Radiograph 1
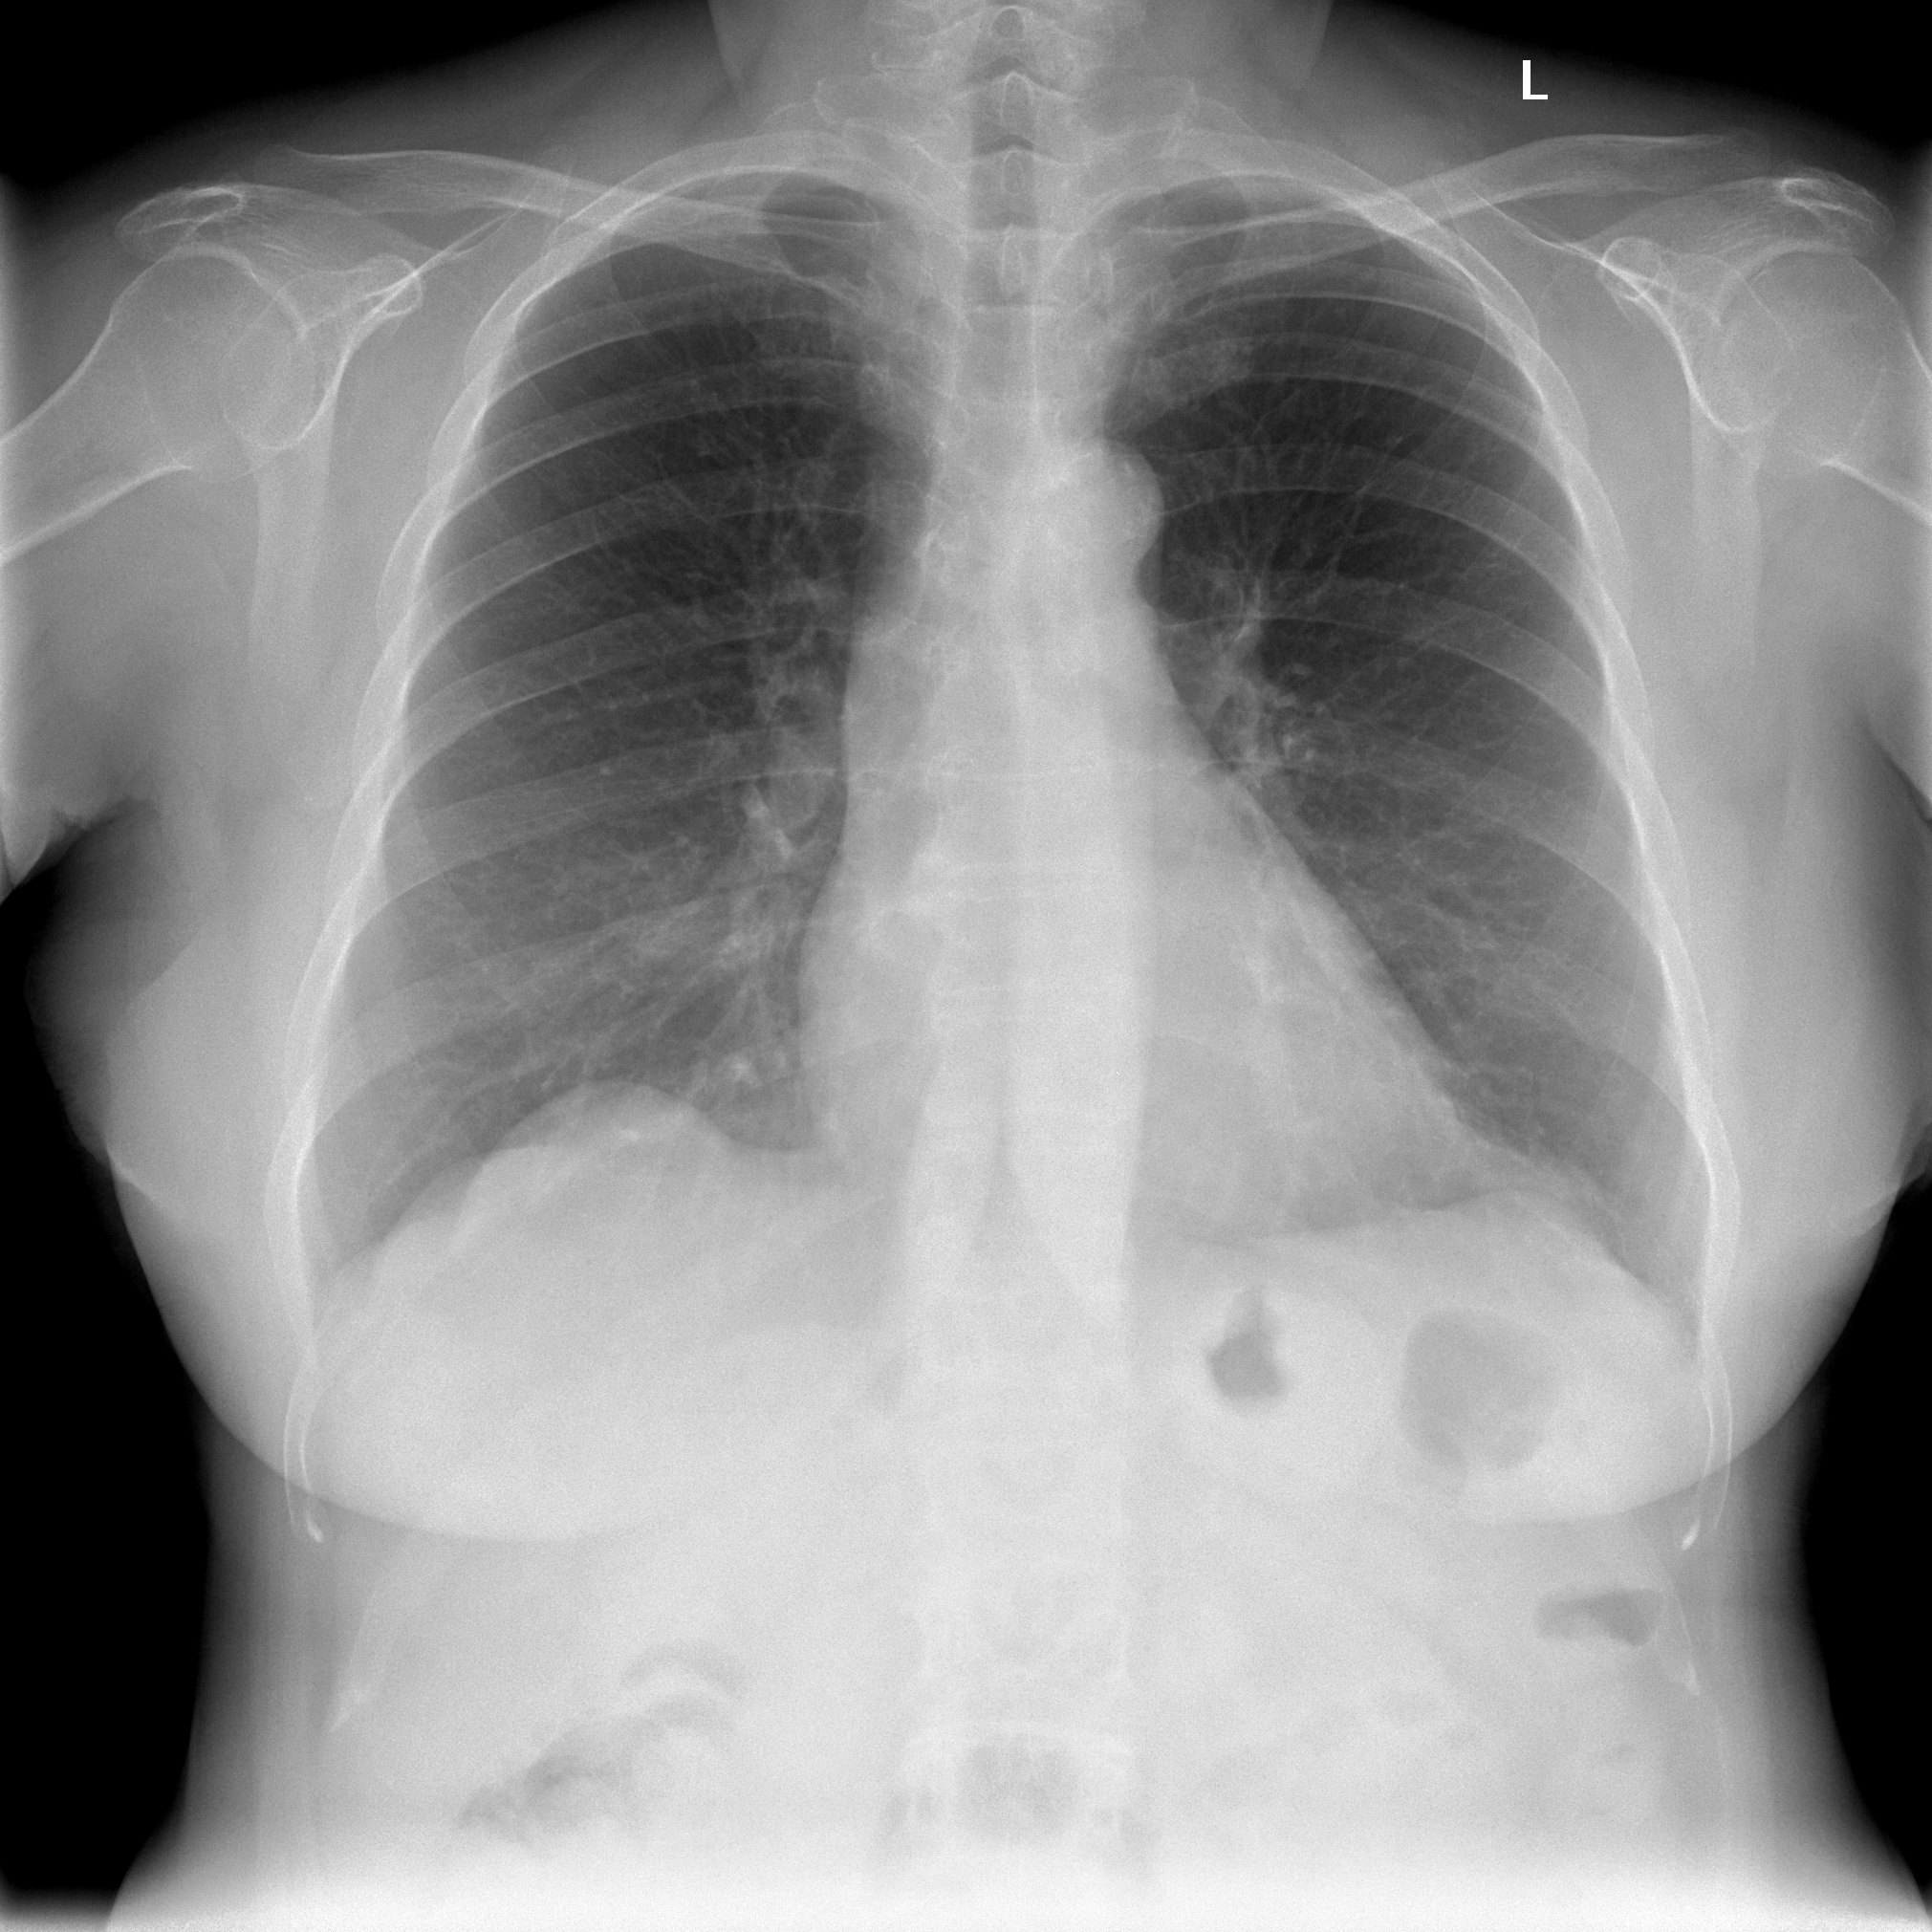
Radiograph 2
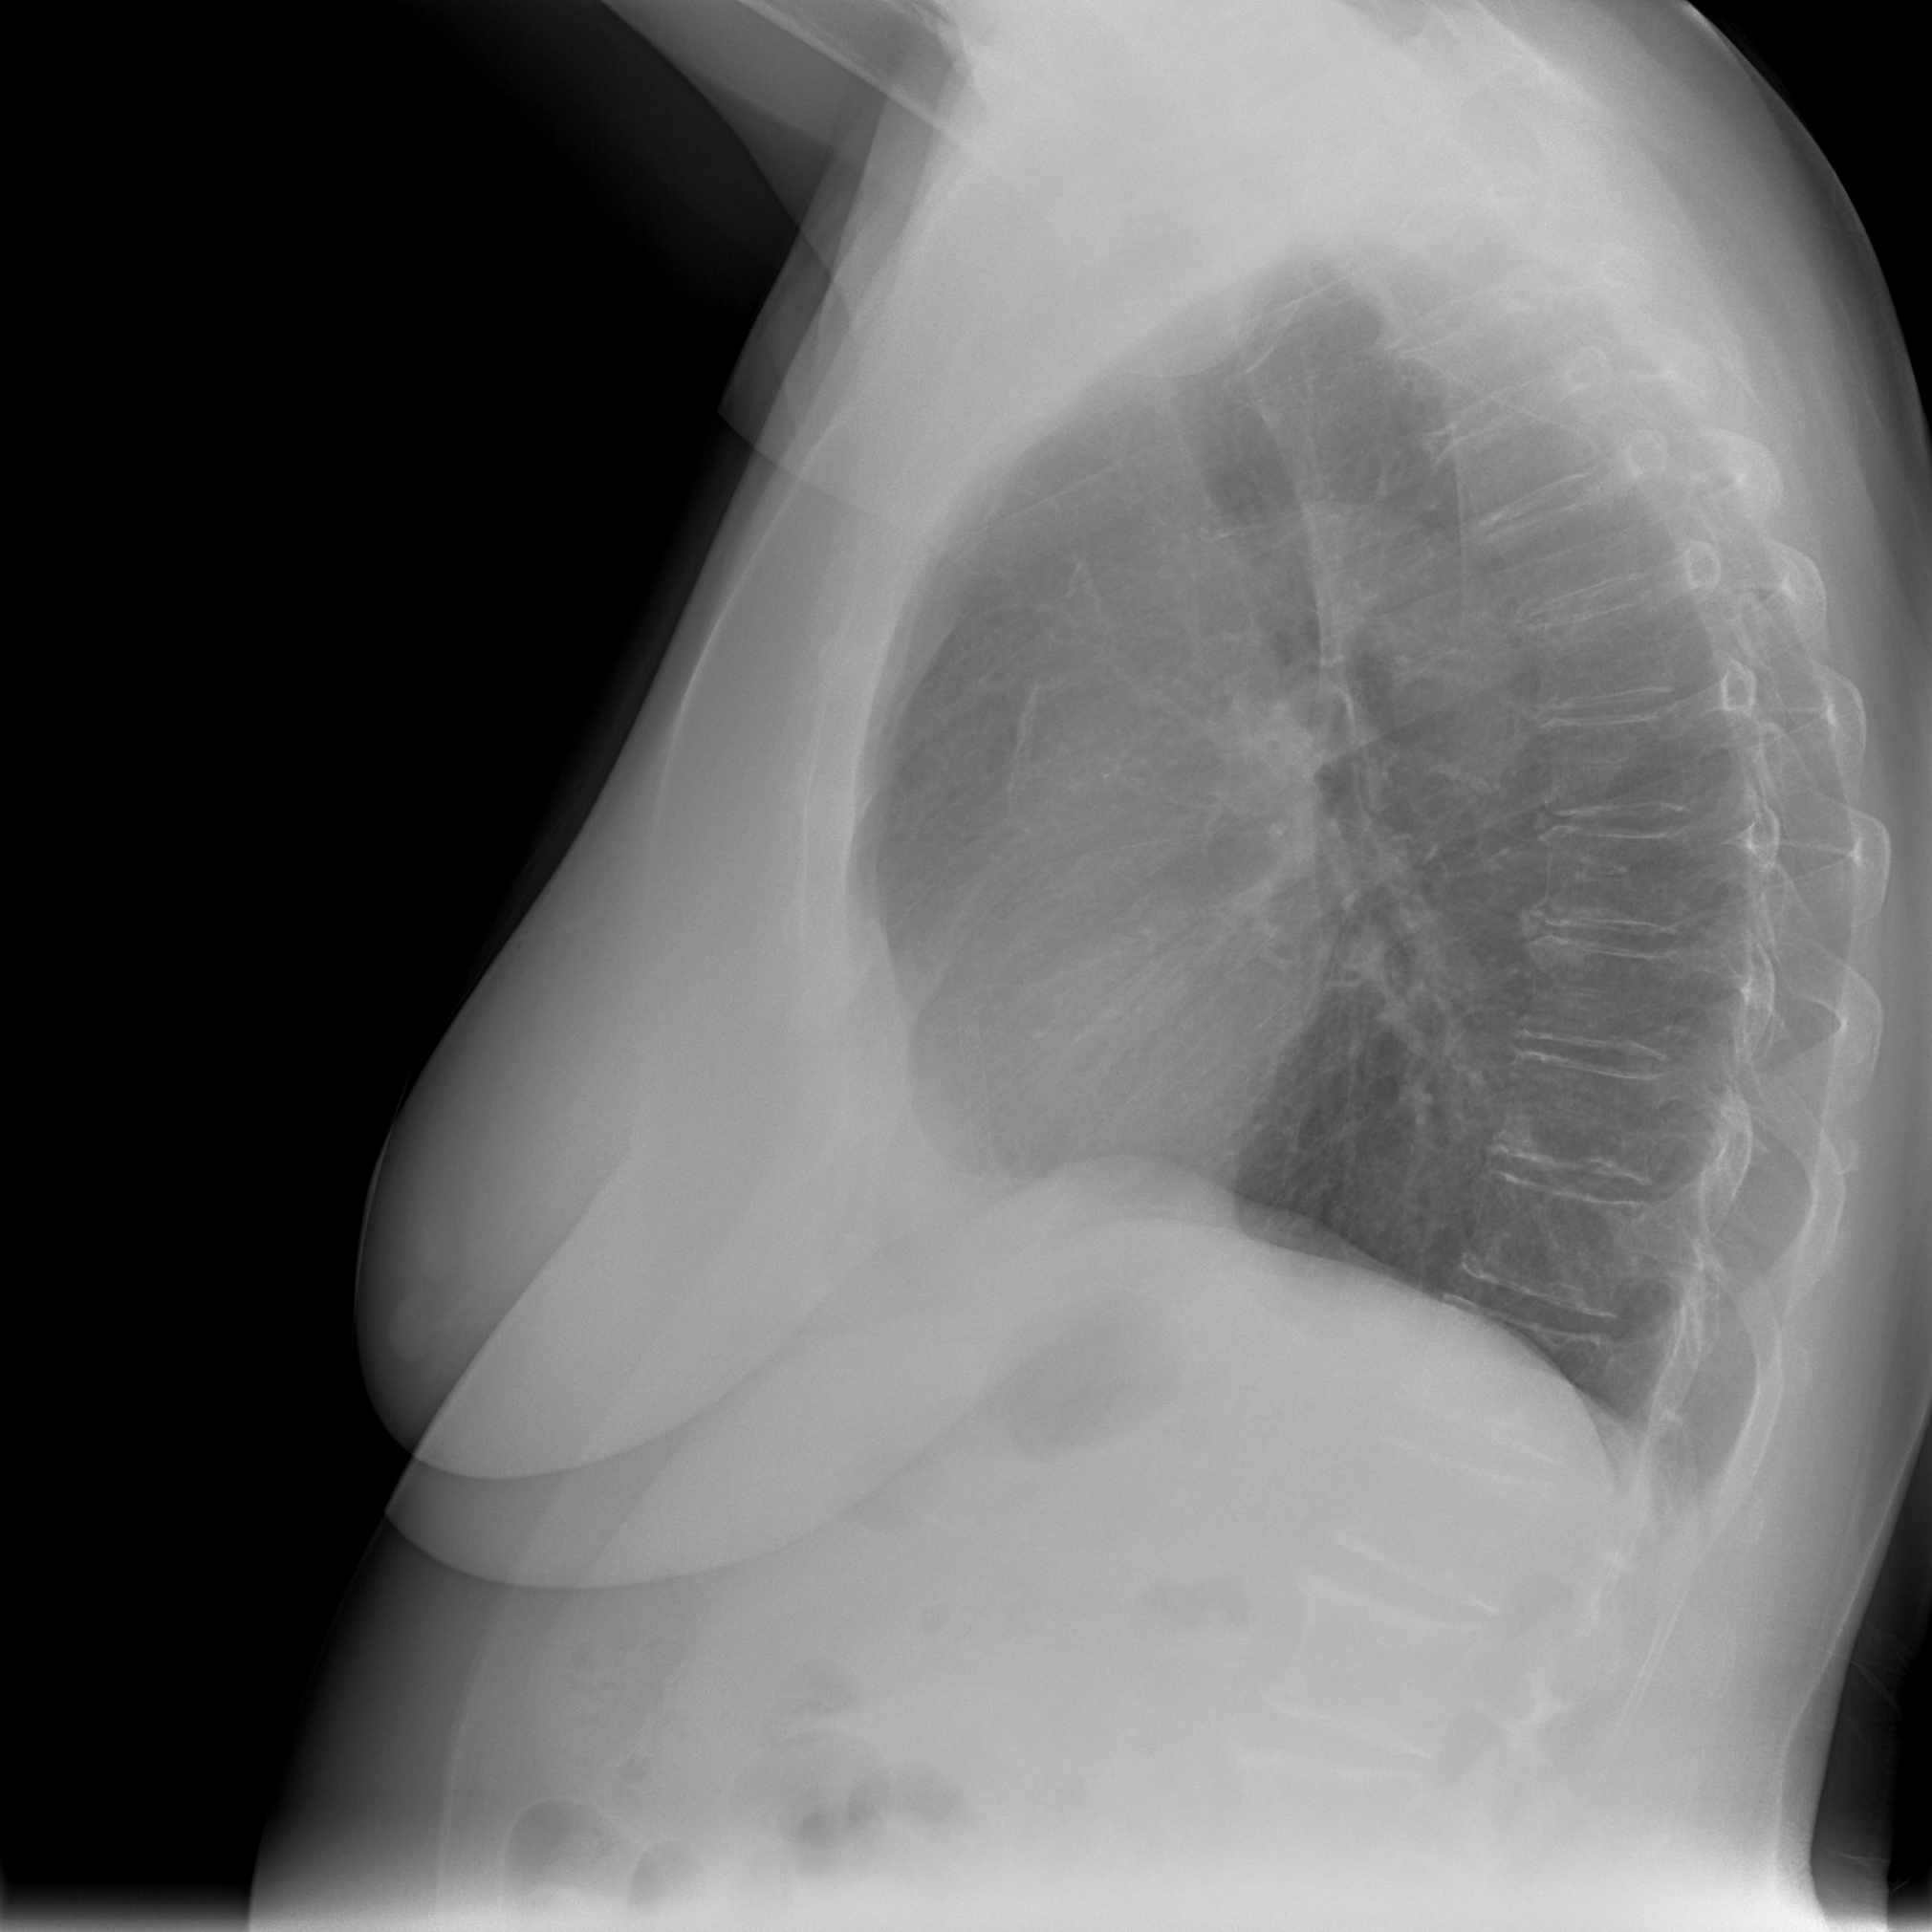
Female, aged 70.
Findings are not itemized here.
Two chest films of the same patient: PA (Radiograph 1), lateral (Radiograph 2).
The patient's COVID-19 swab test came back positive.
No apparent lung pathology was recorded.